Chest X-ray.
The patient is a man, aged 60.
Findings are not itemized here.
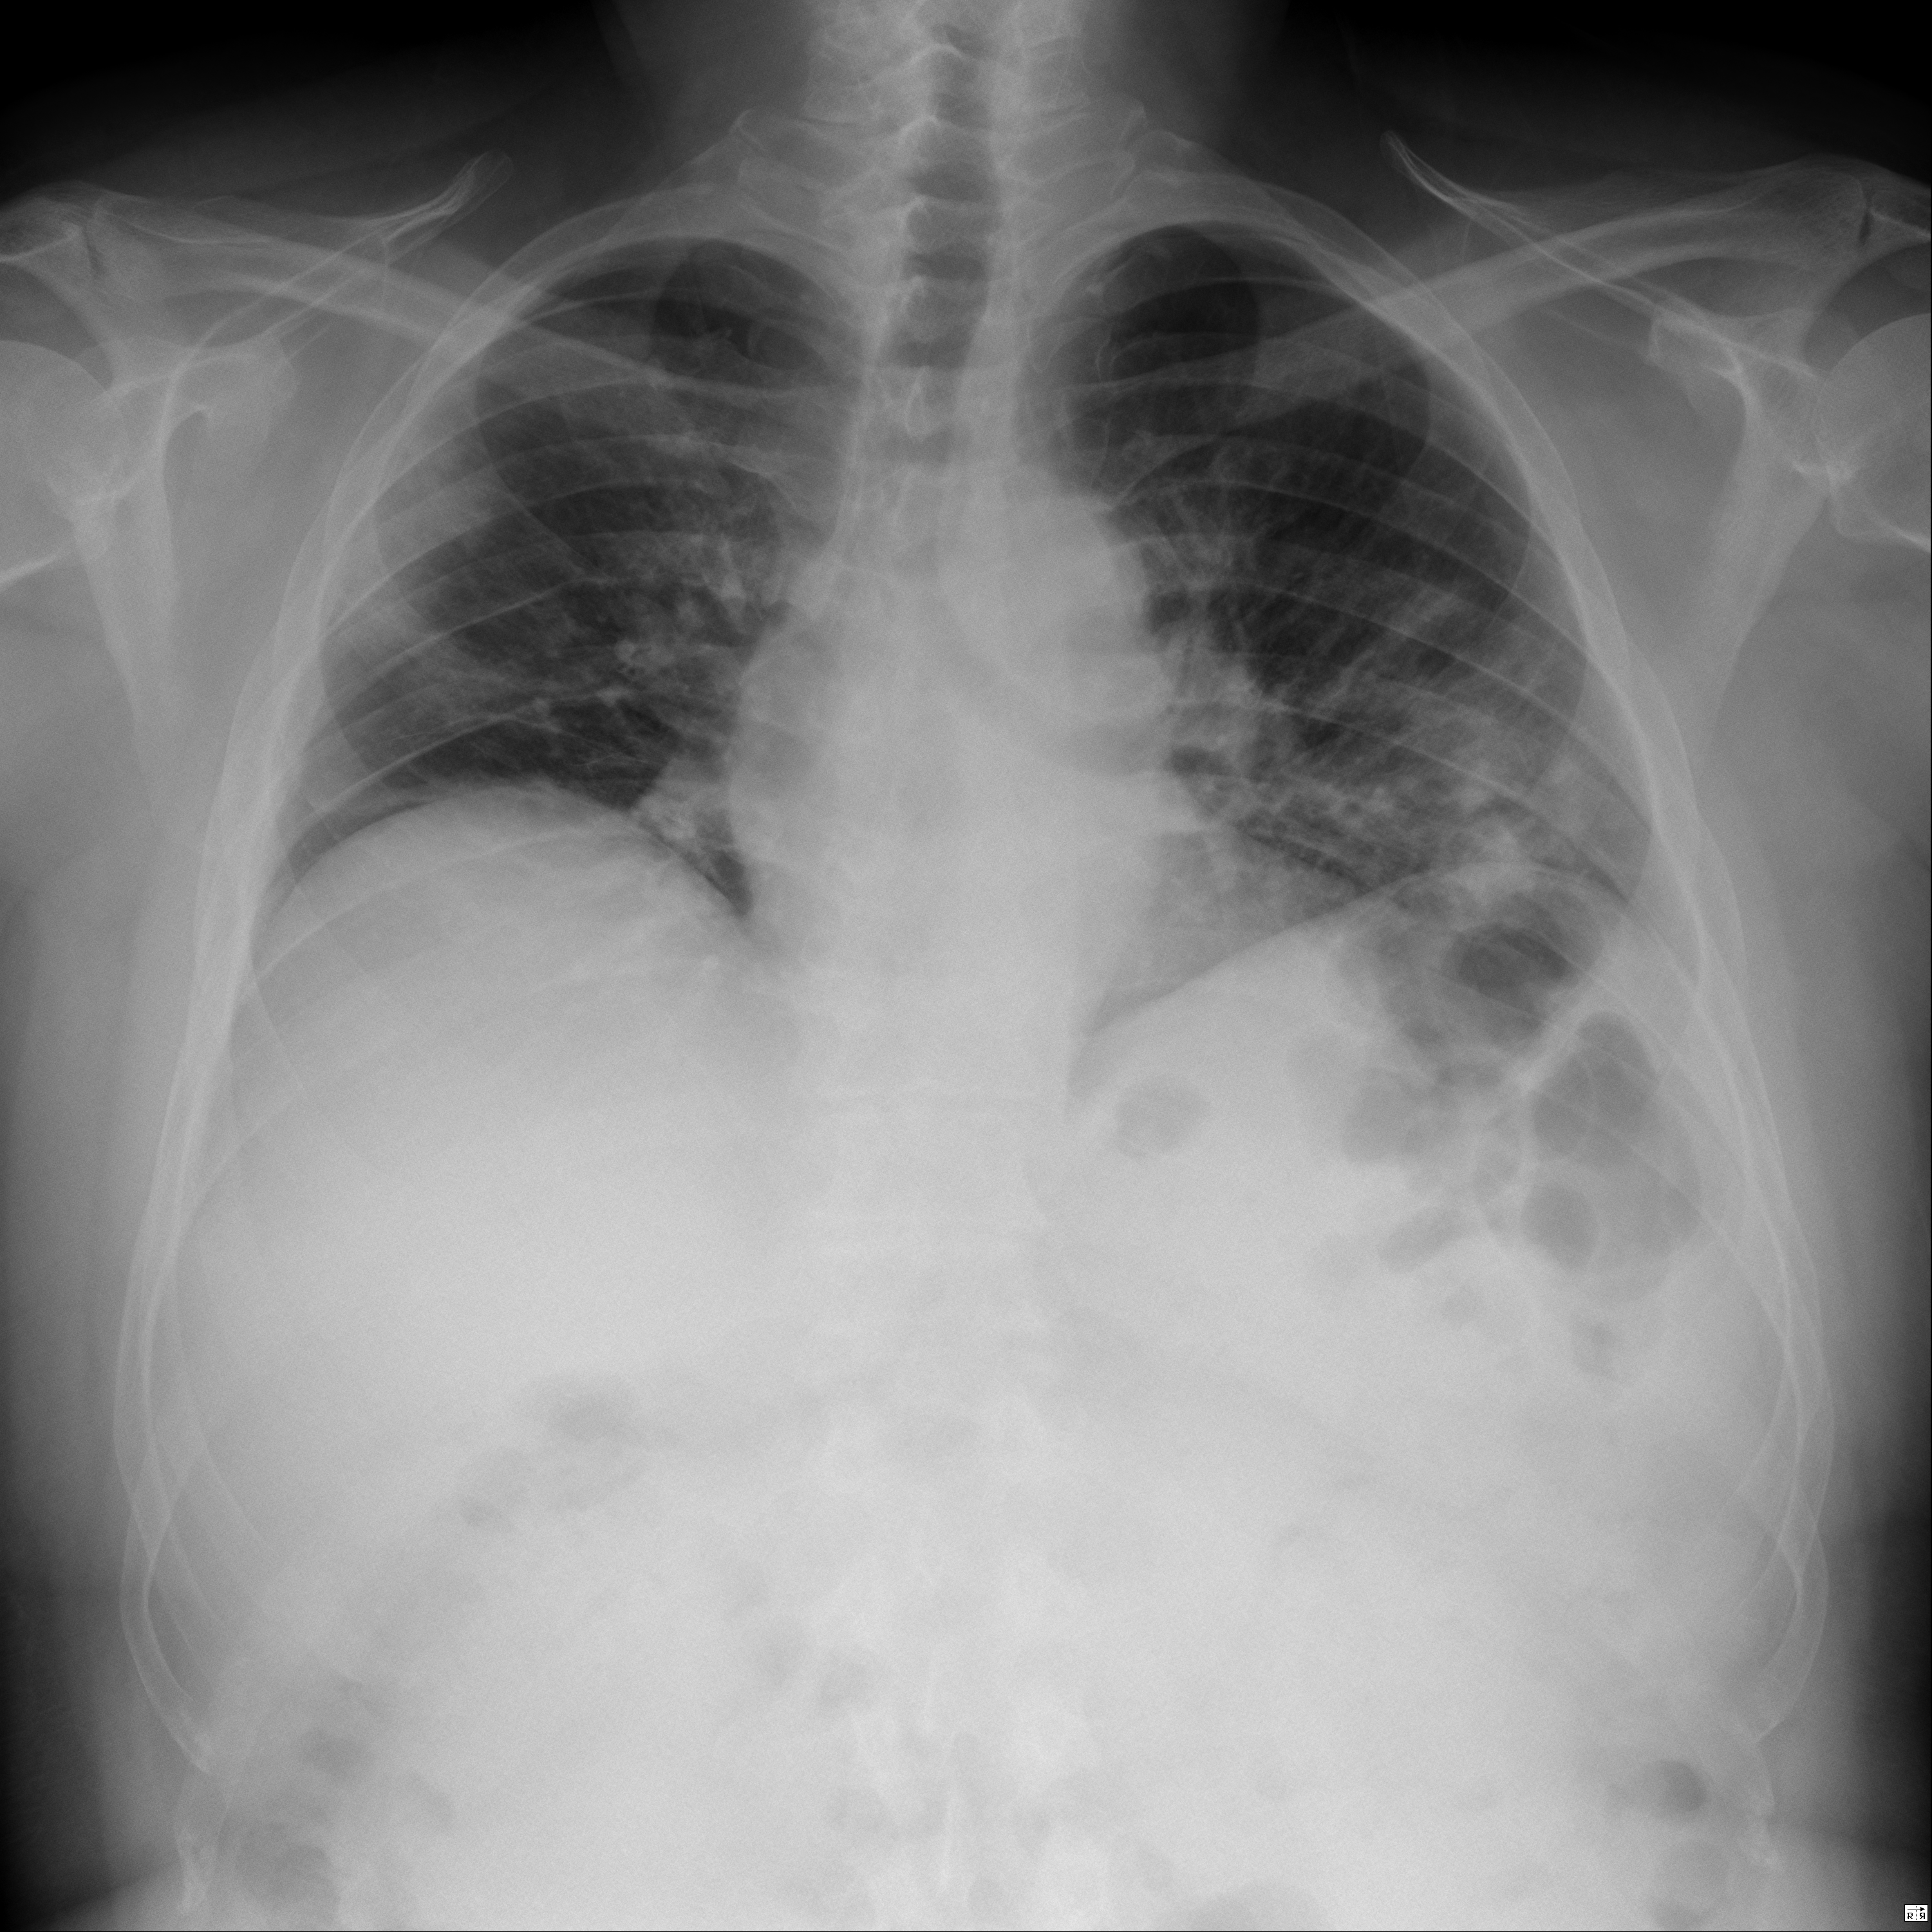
The patient's COVID-19 swab test came back positive.